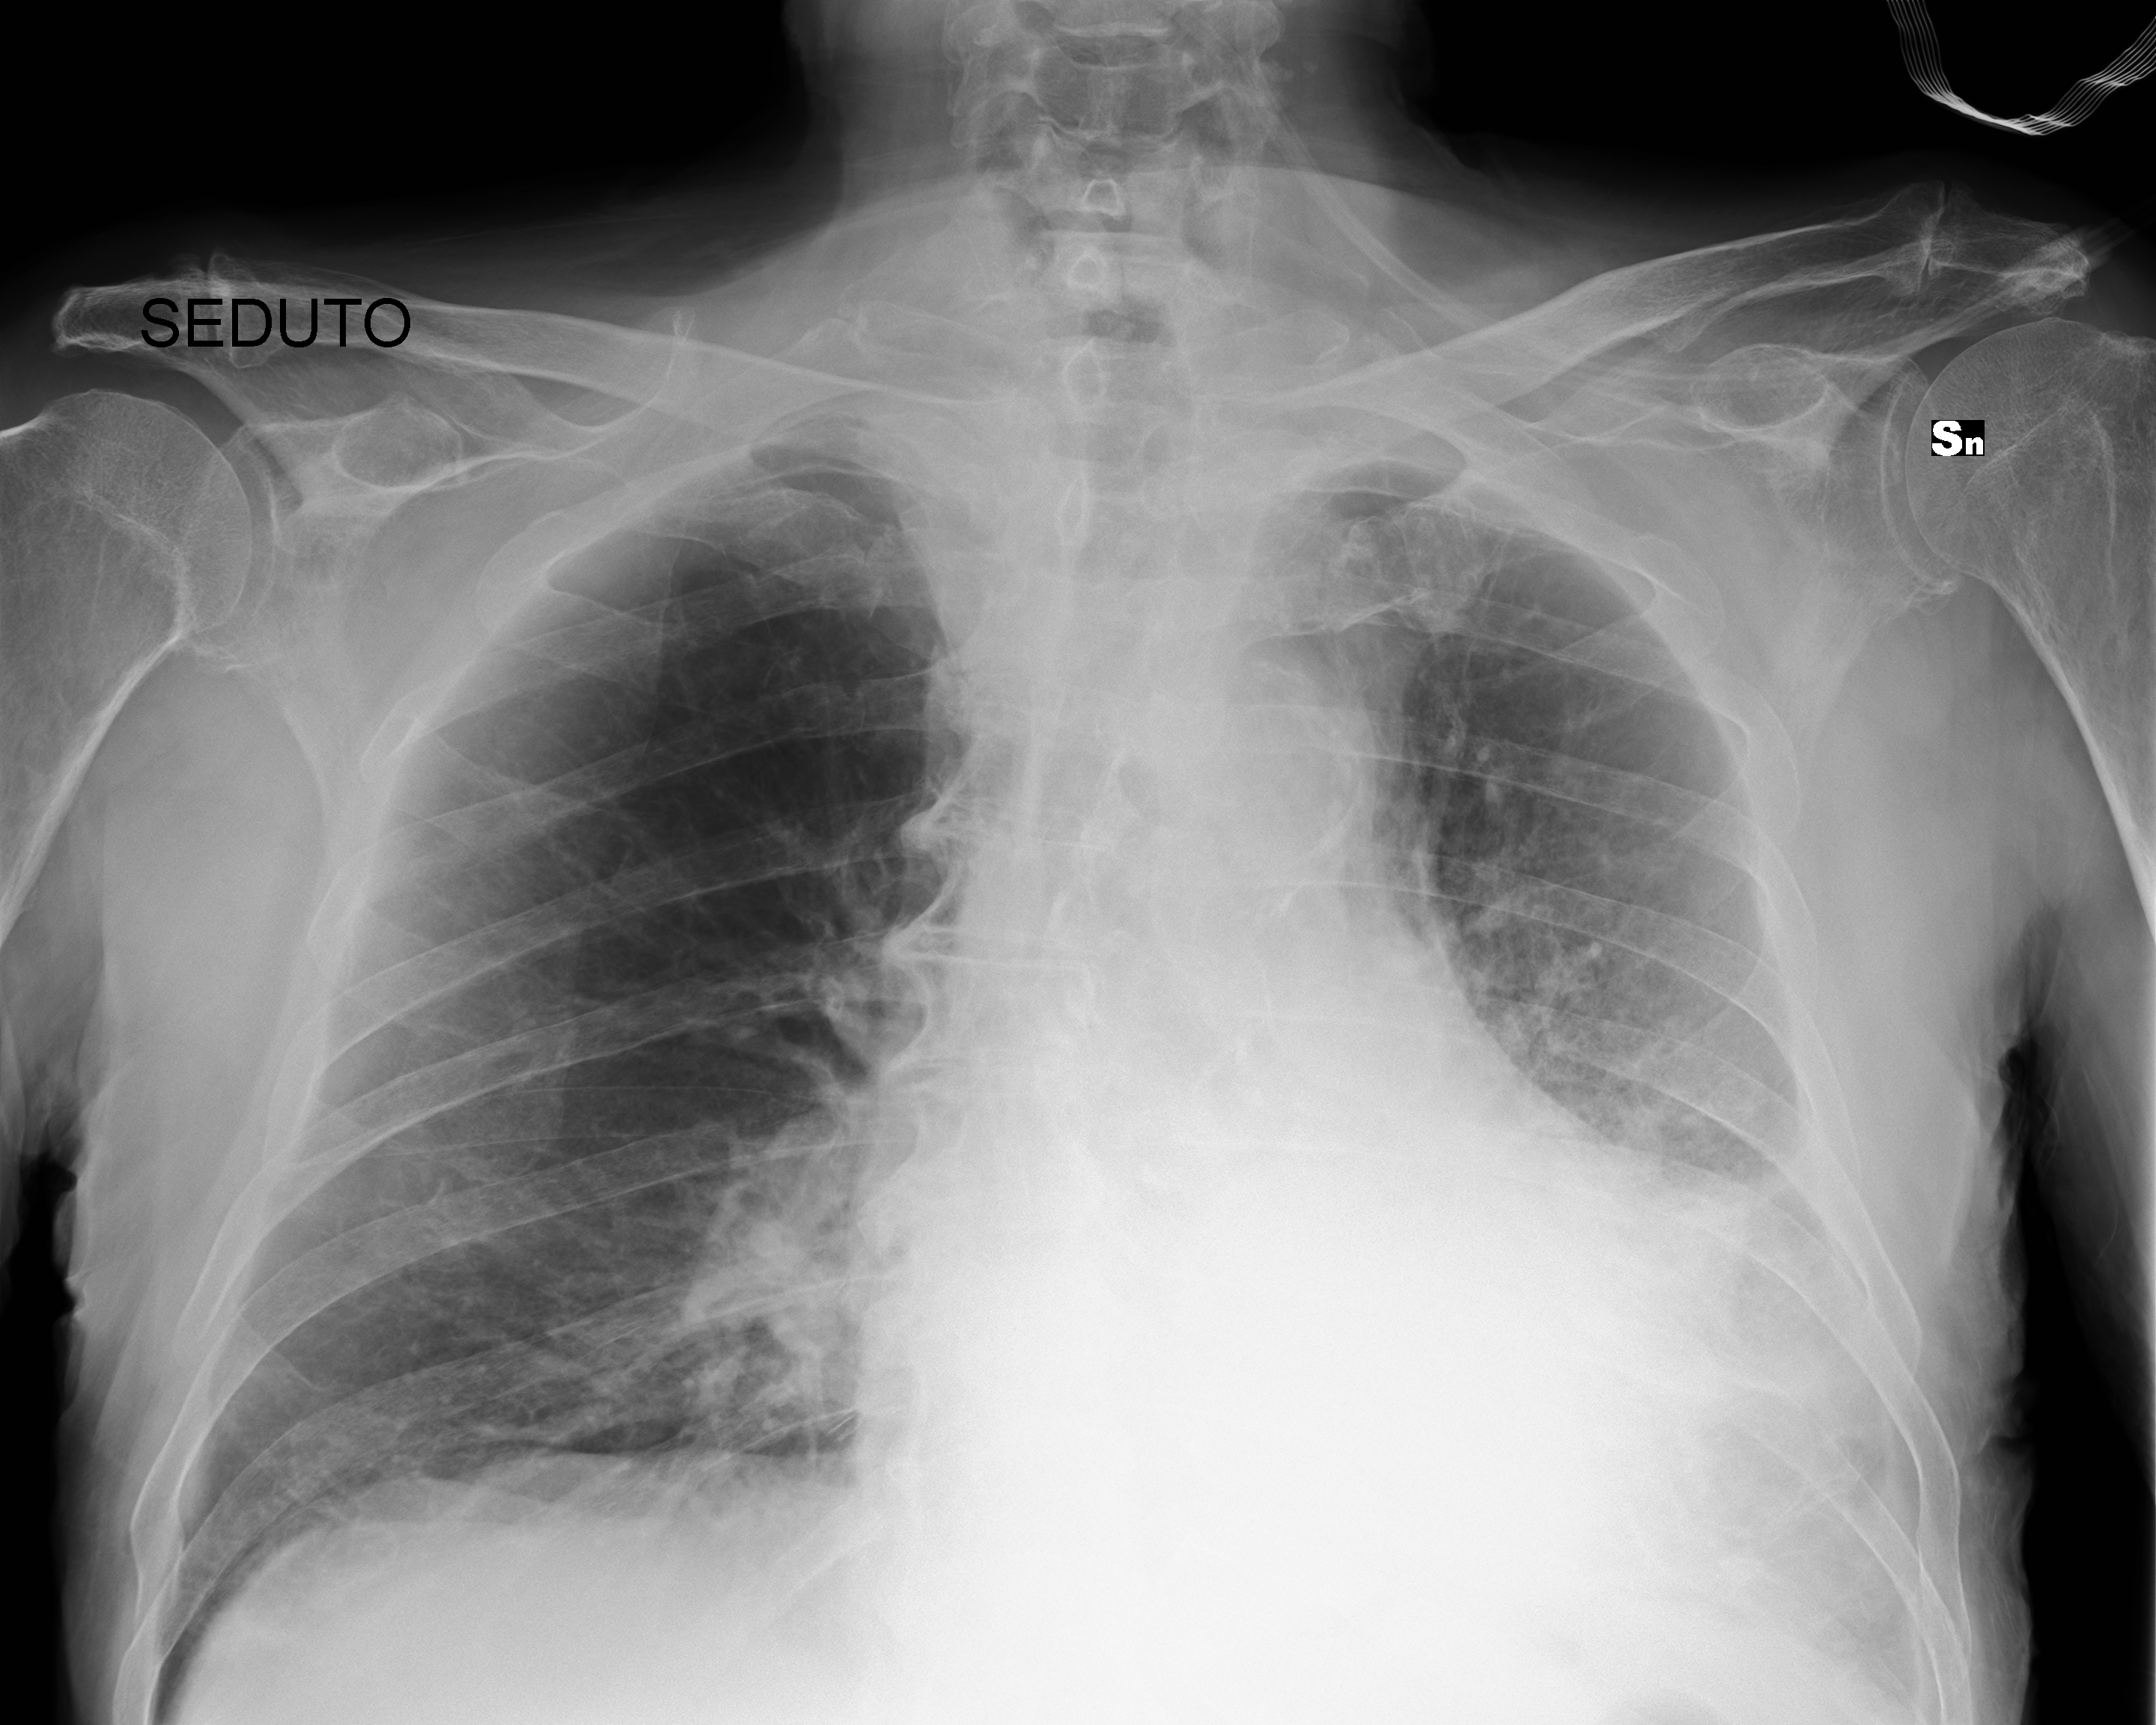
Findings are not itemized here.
Study: CXR
SARS-CoV-2 swab result: positive (virus detected)